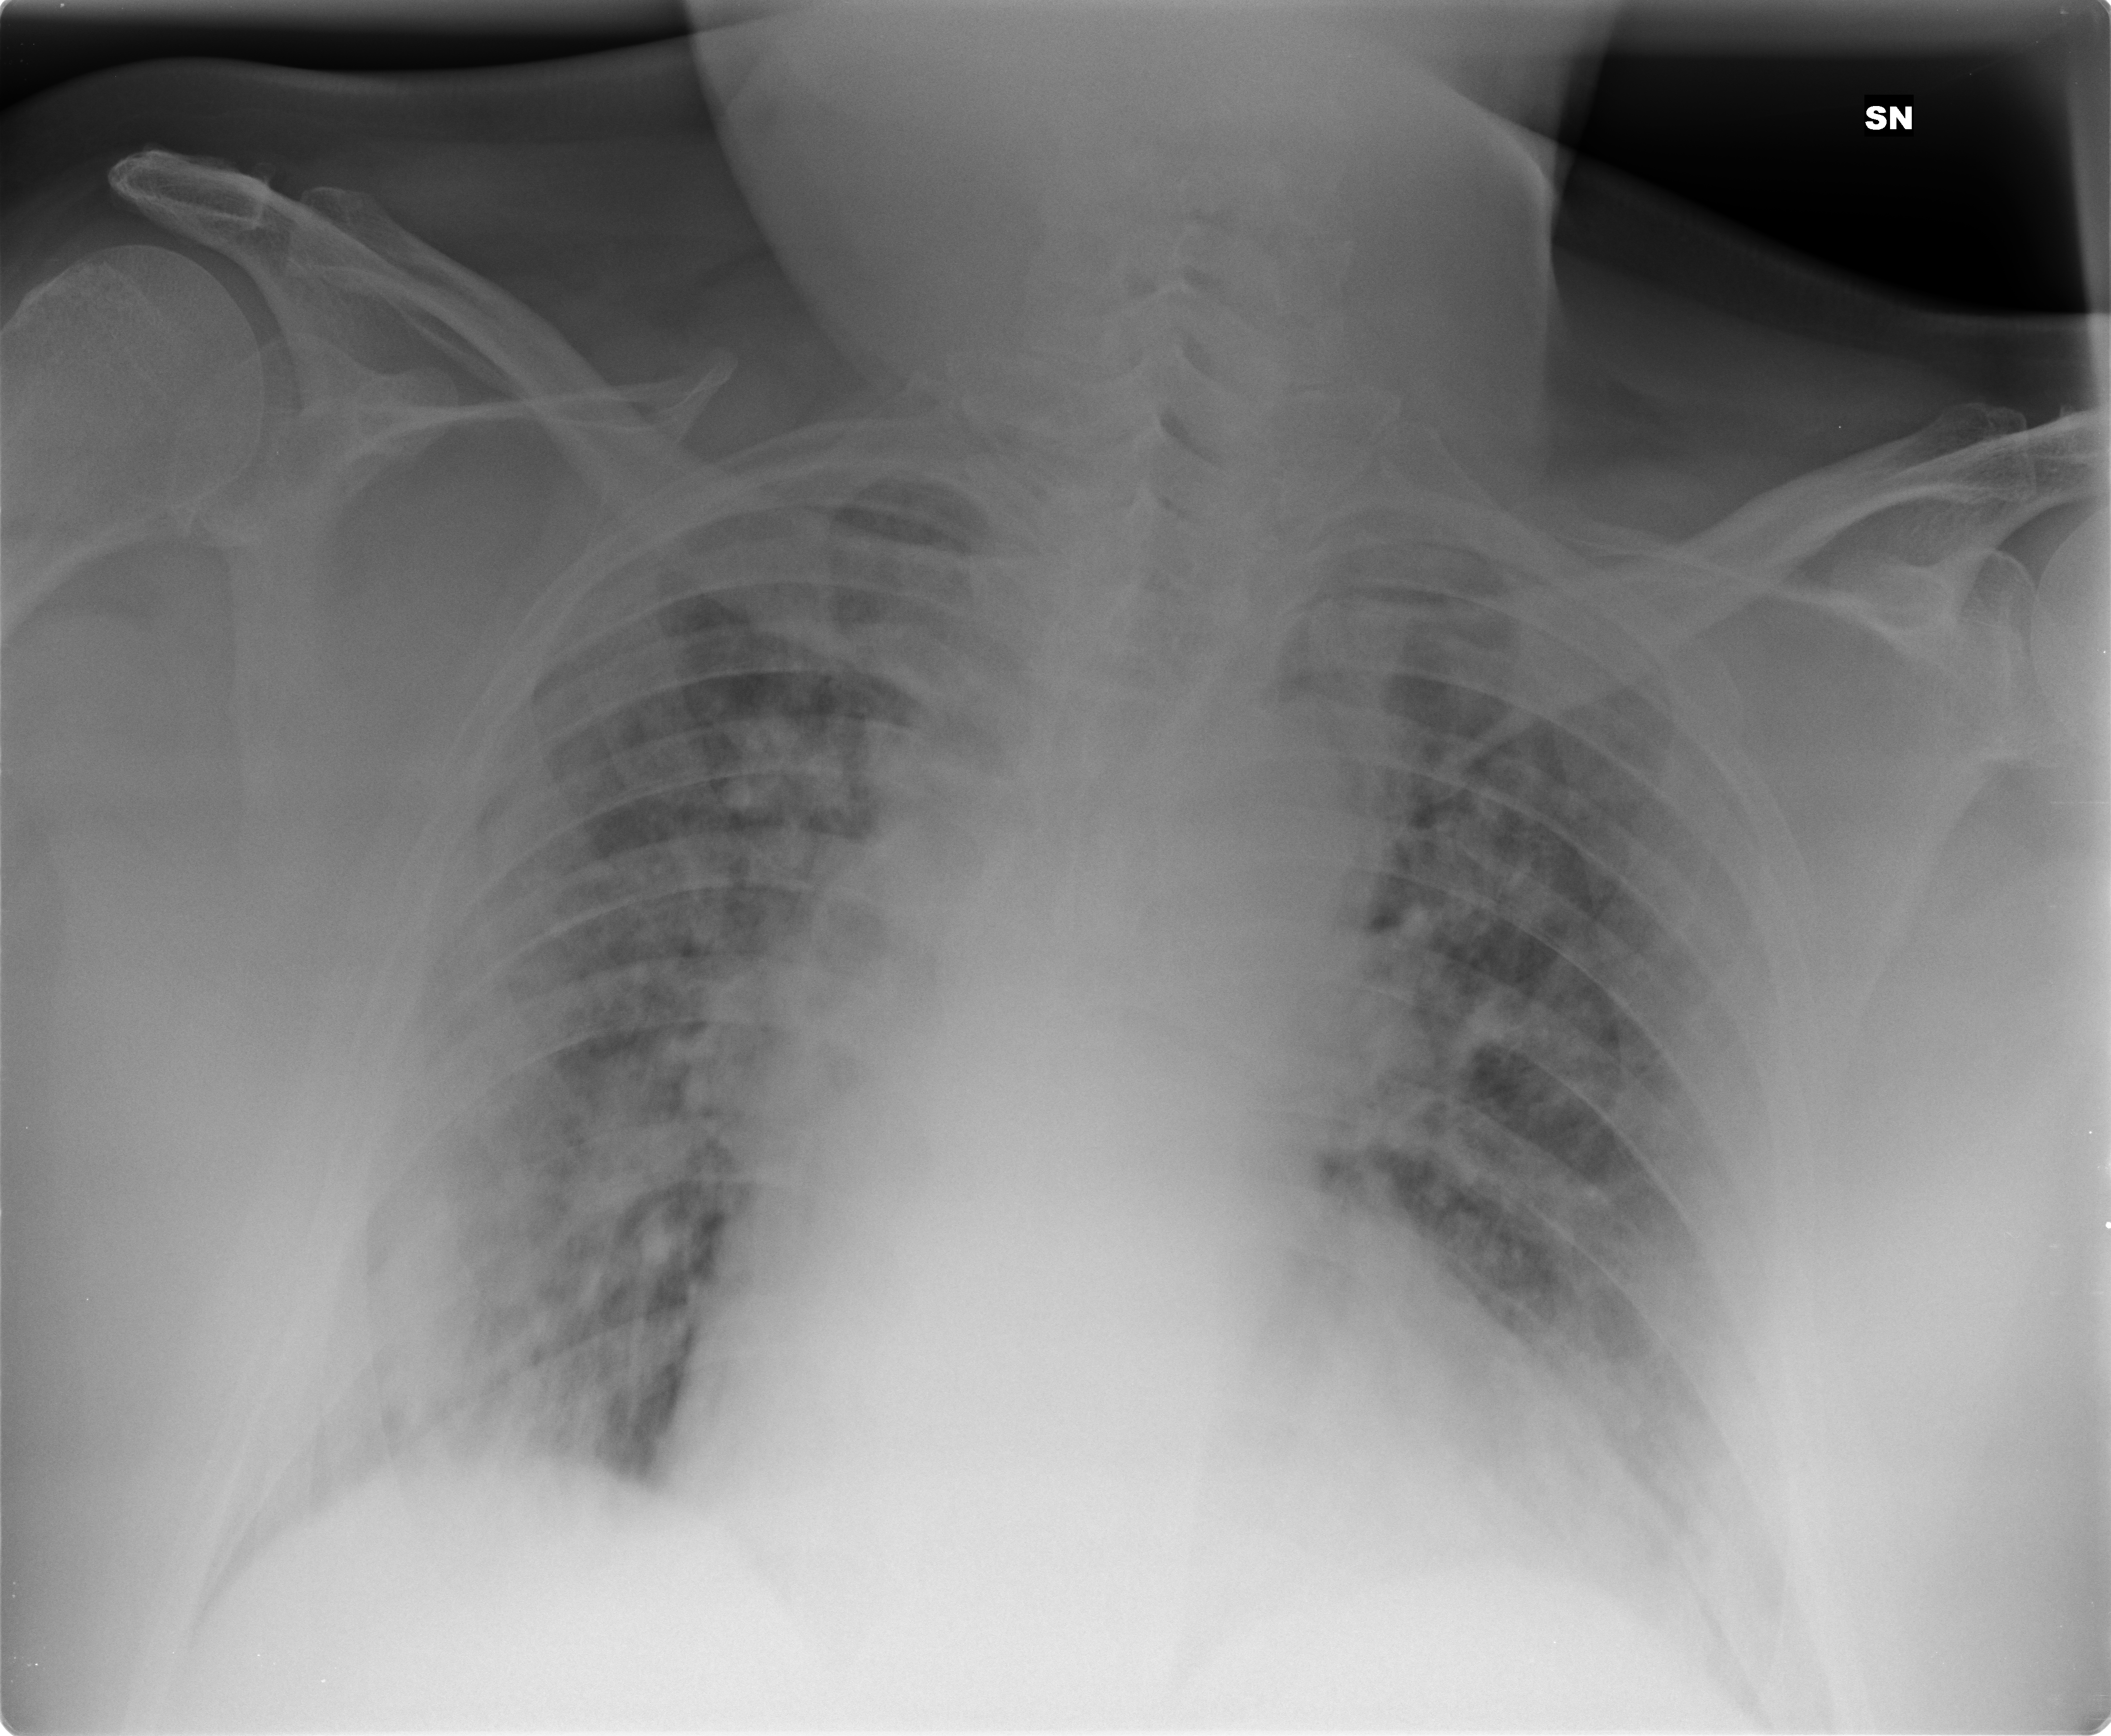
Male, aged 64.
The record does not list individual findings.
Chest X-ray.
A radiological abnormality was recorded on review by radiologists.
The patient tested positive for COVID-19 on a nasopharyngeal swab.